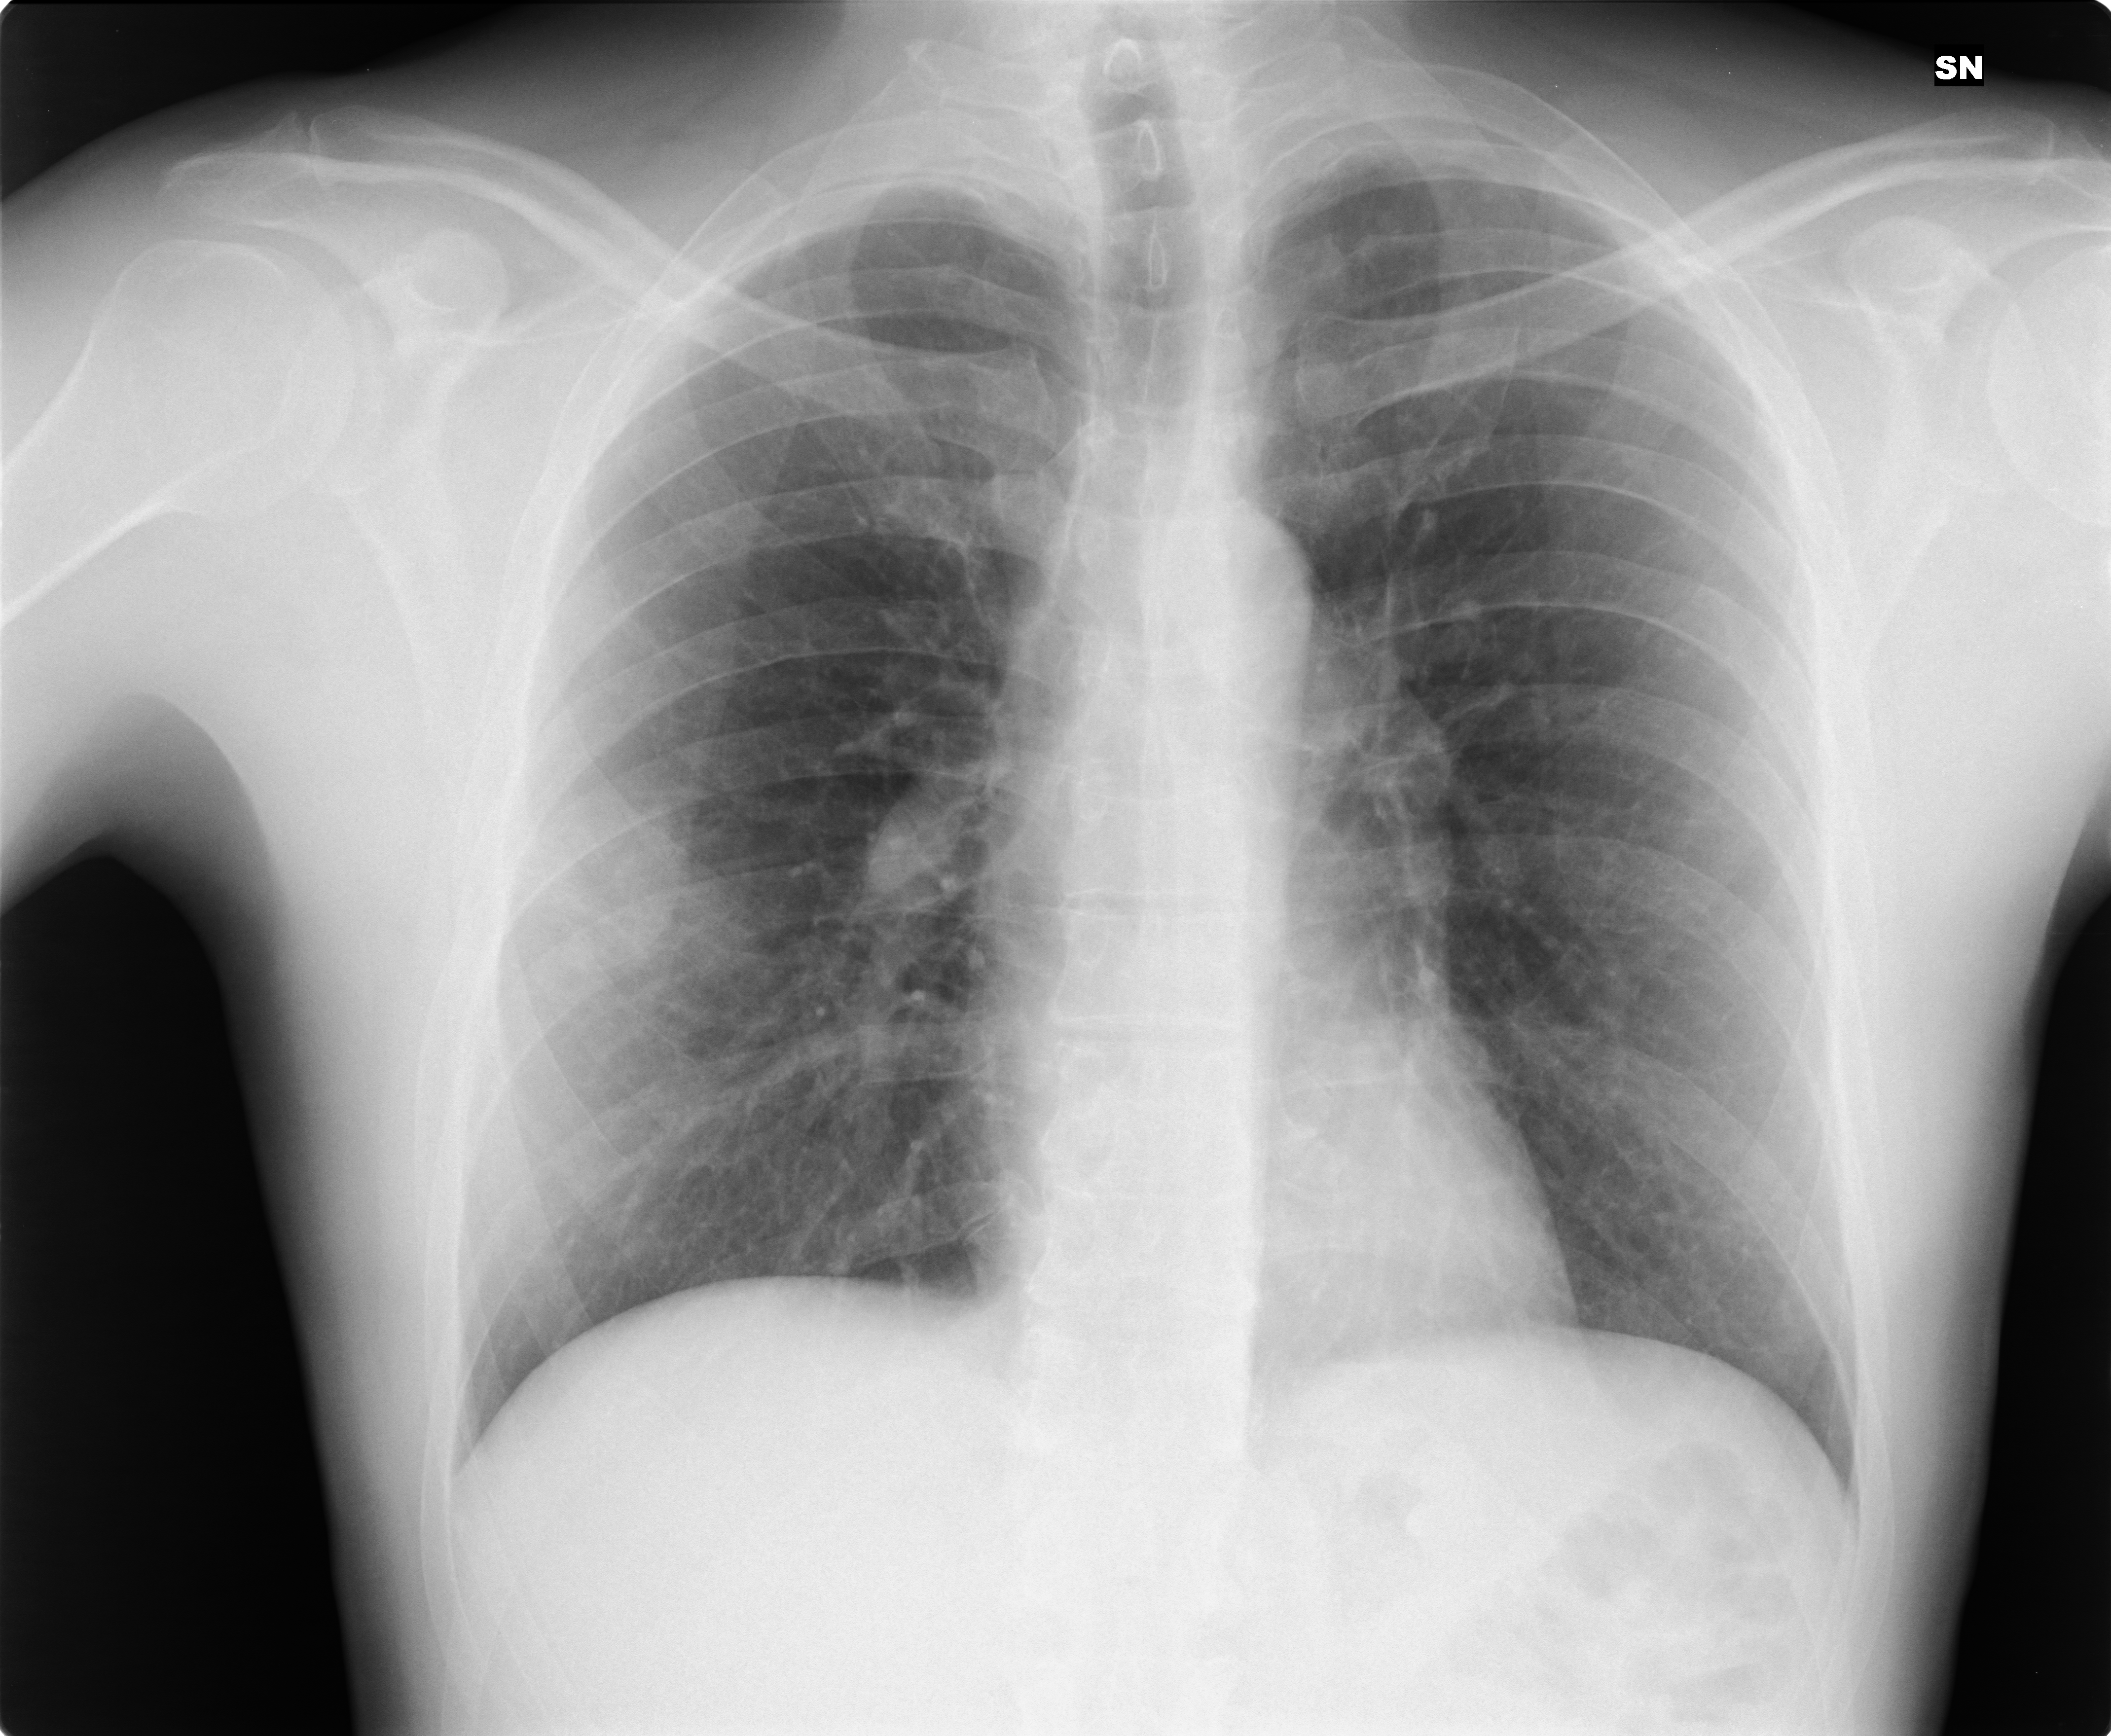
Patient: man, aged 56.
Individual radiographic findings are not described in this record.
Examination: chest radiograph.
Radiologists classed the examination as showing a radiological finding.
A nasopharyngeal swab confirmed SARS-CoV-2 infection in this patient.